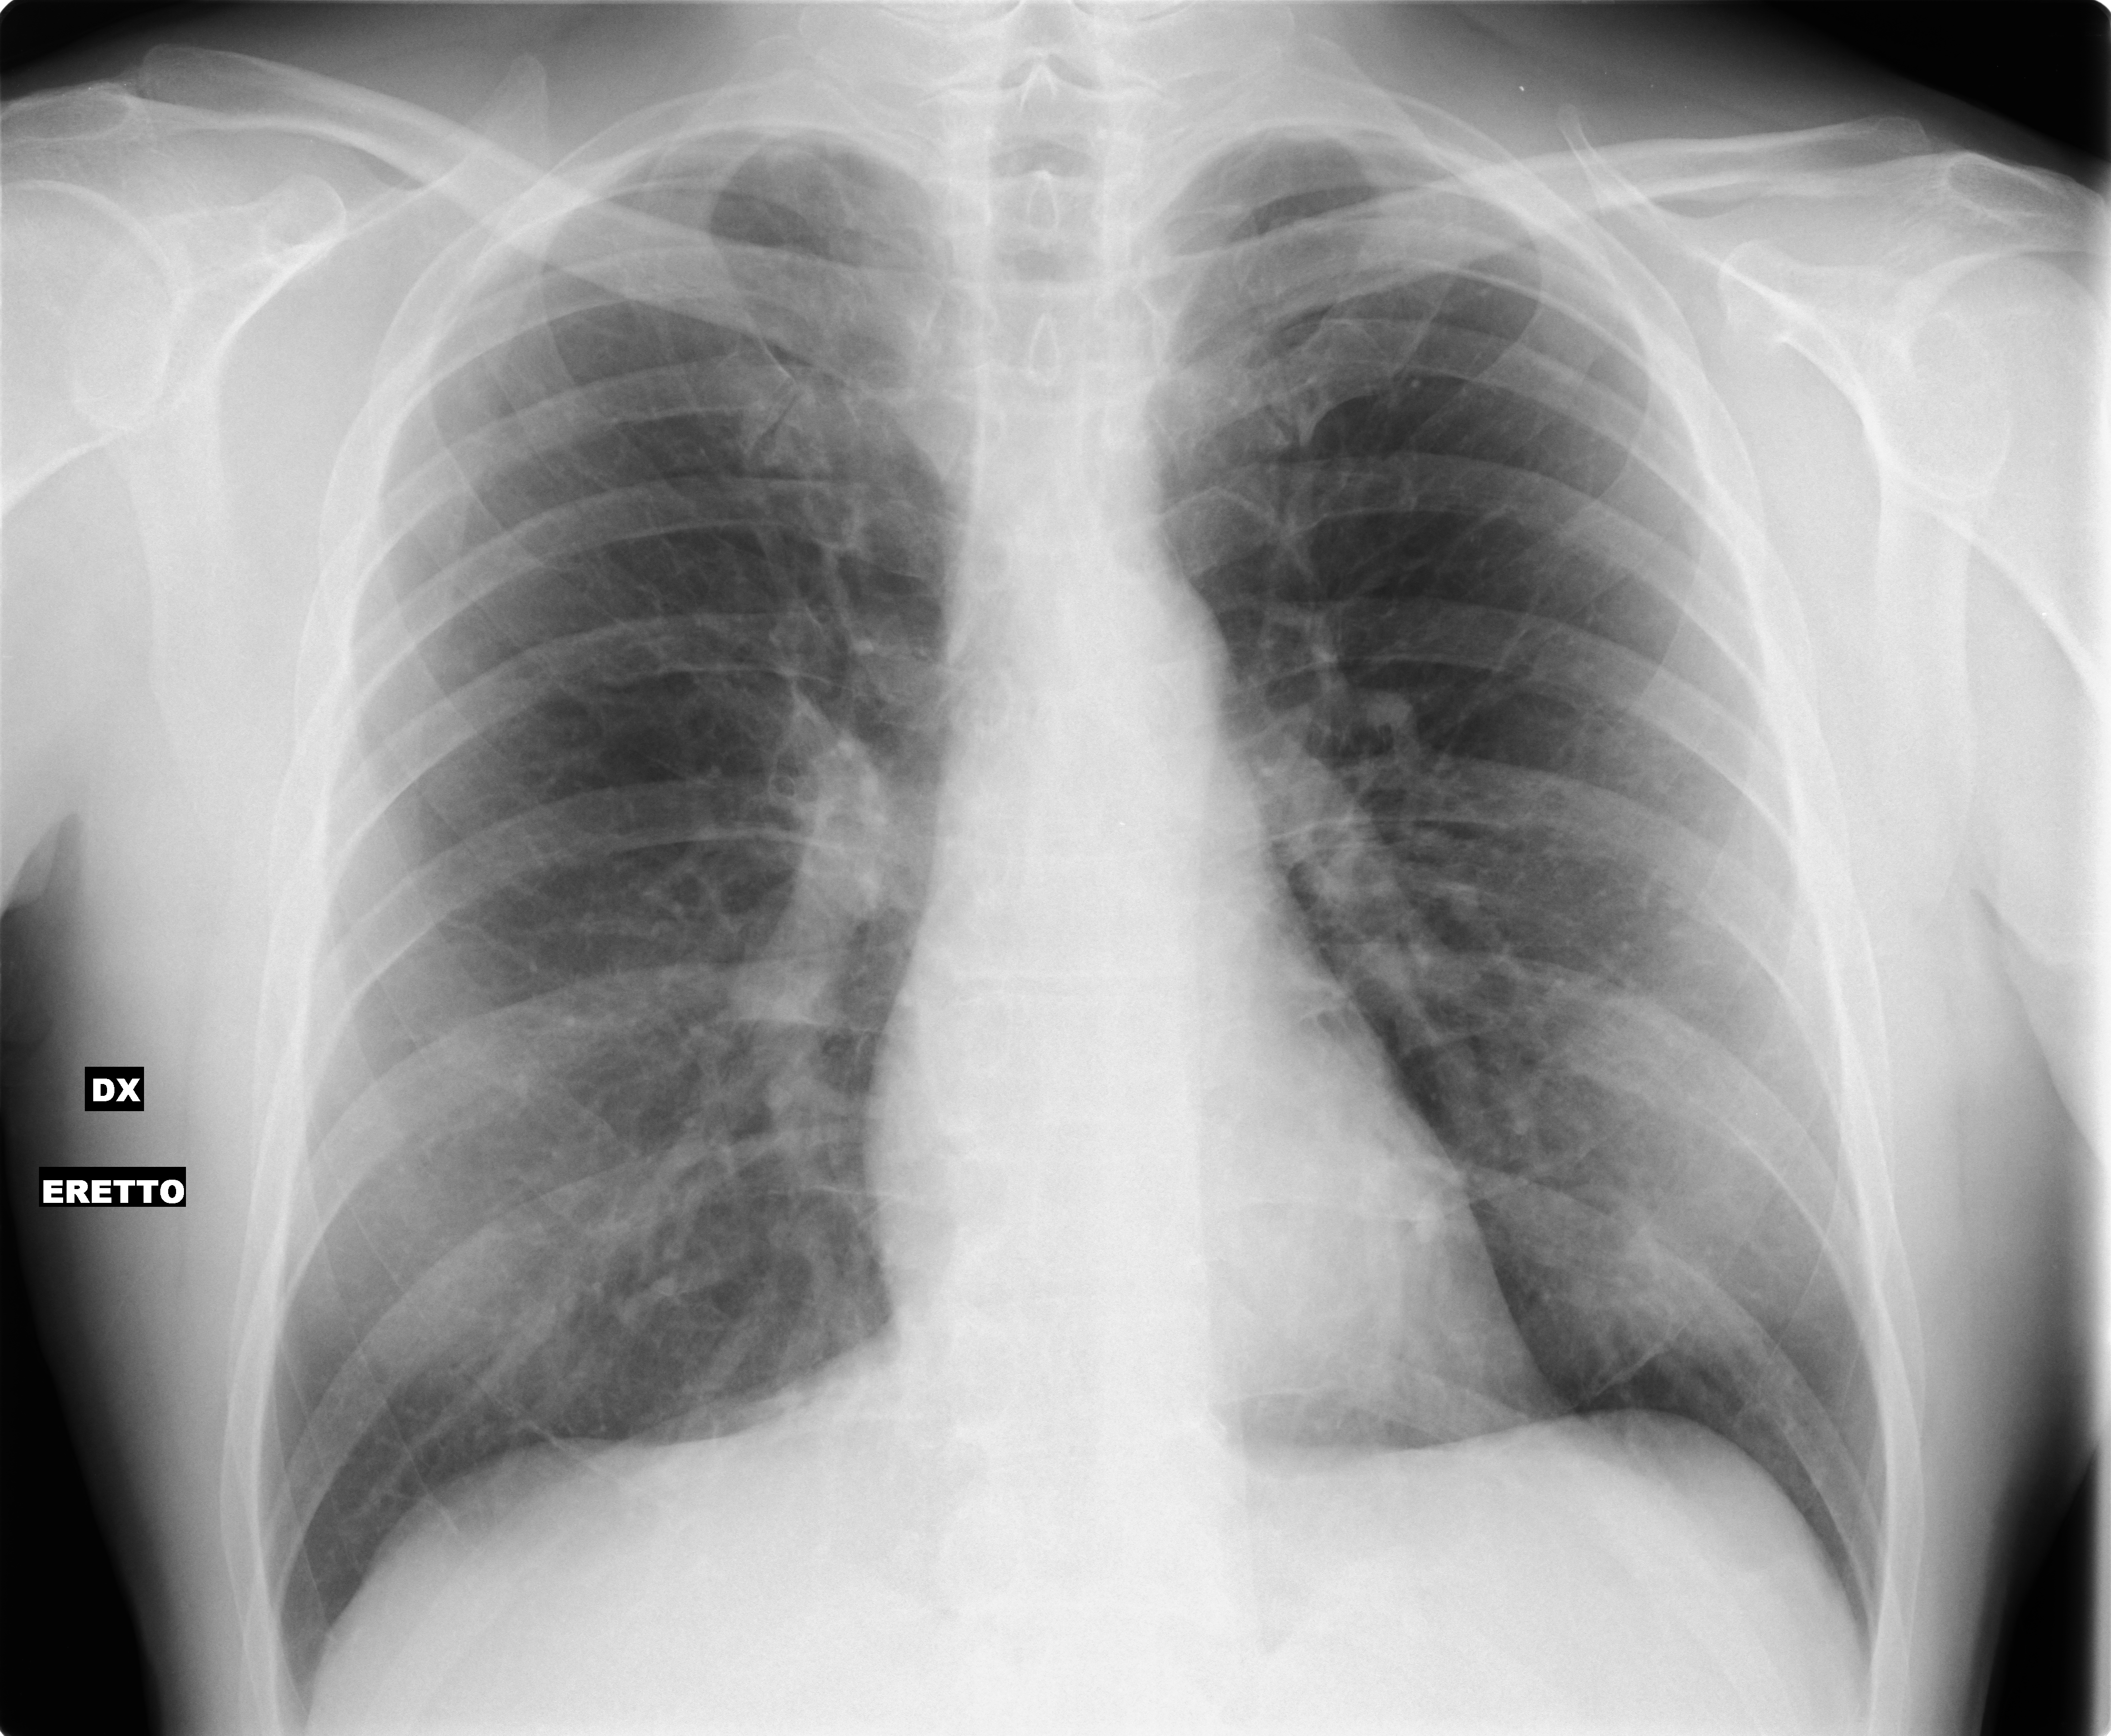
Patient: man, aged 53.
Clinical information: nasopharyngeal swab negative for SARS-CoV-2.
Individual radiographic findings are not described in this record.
Chest X-ray (CXR).
Radiologists classed the examination as showing a radiological finding.